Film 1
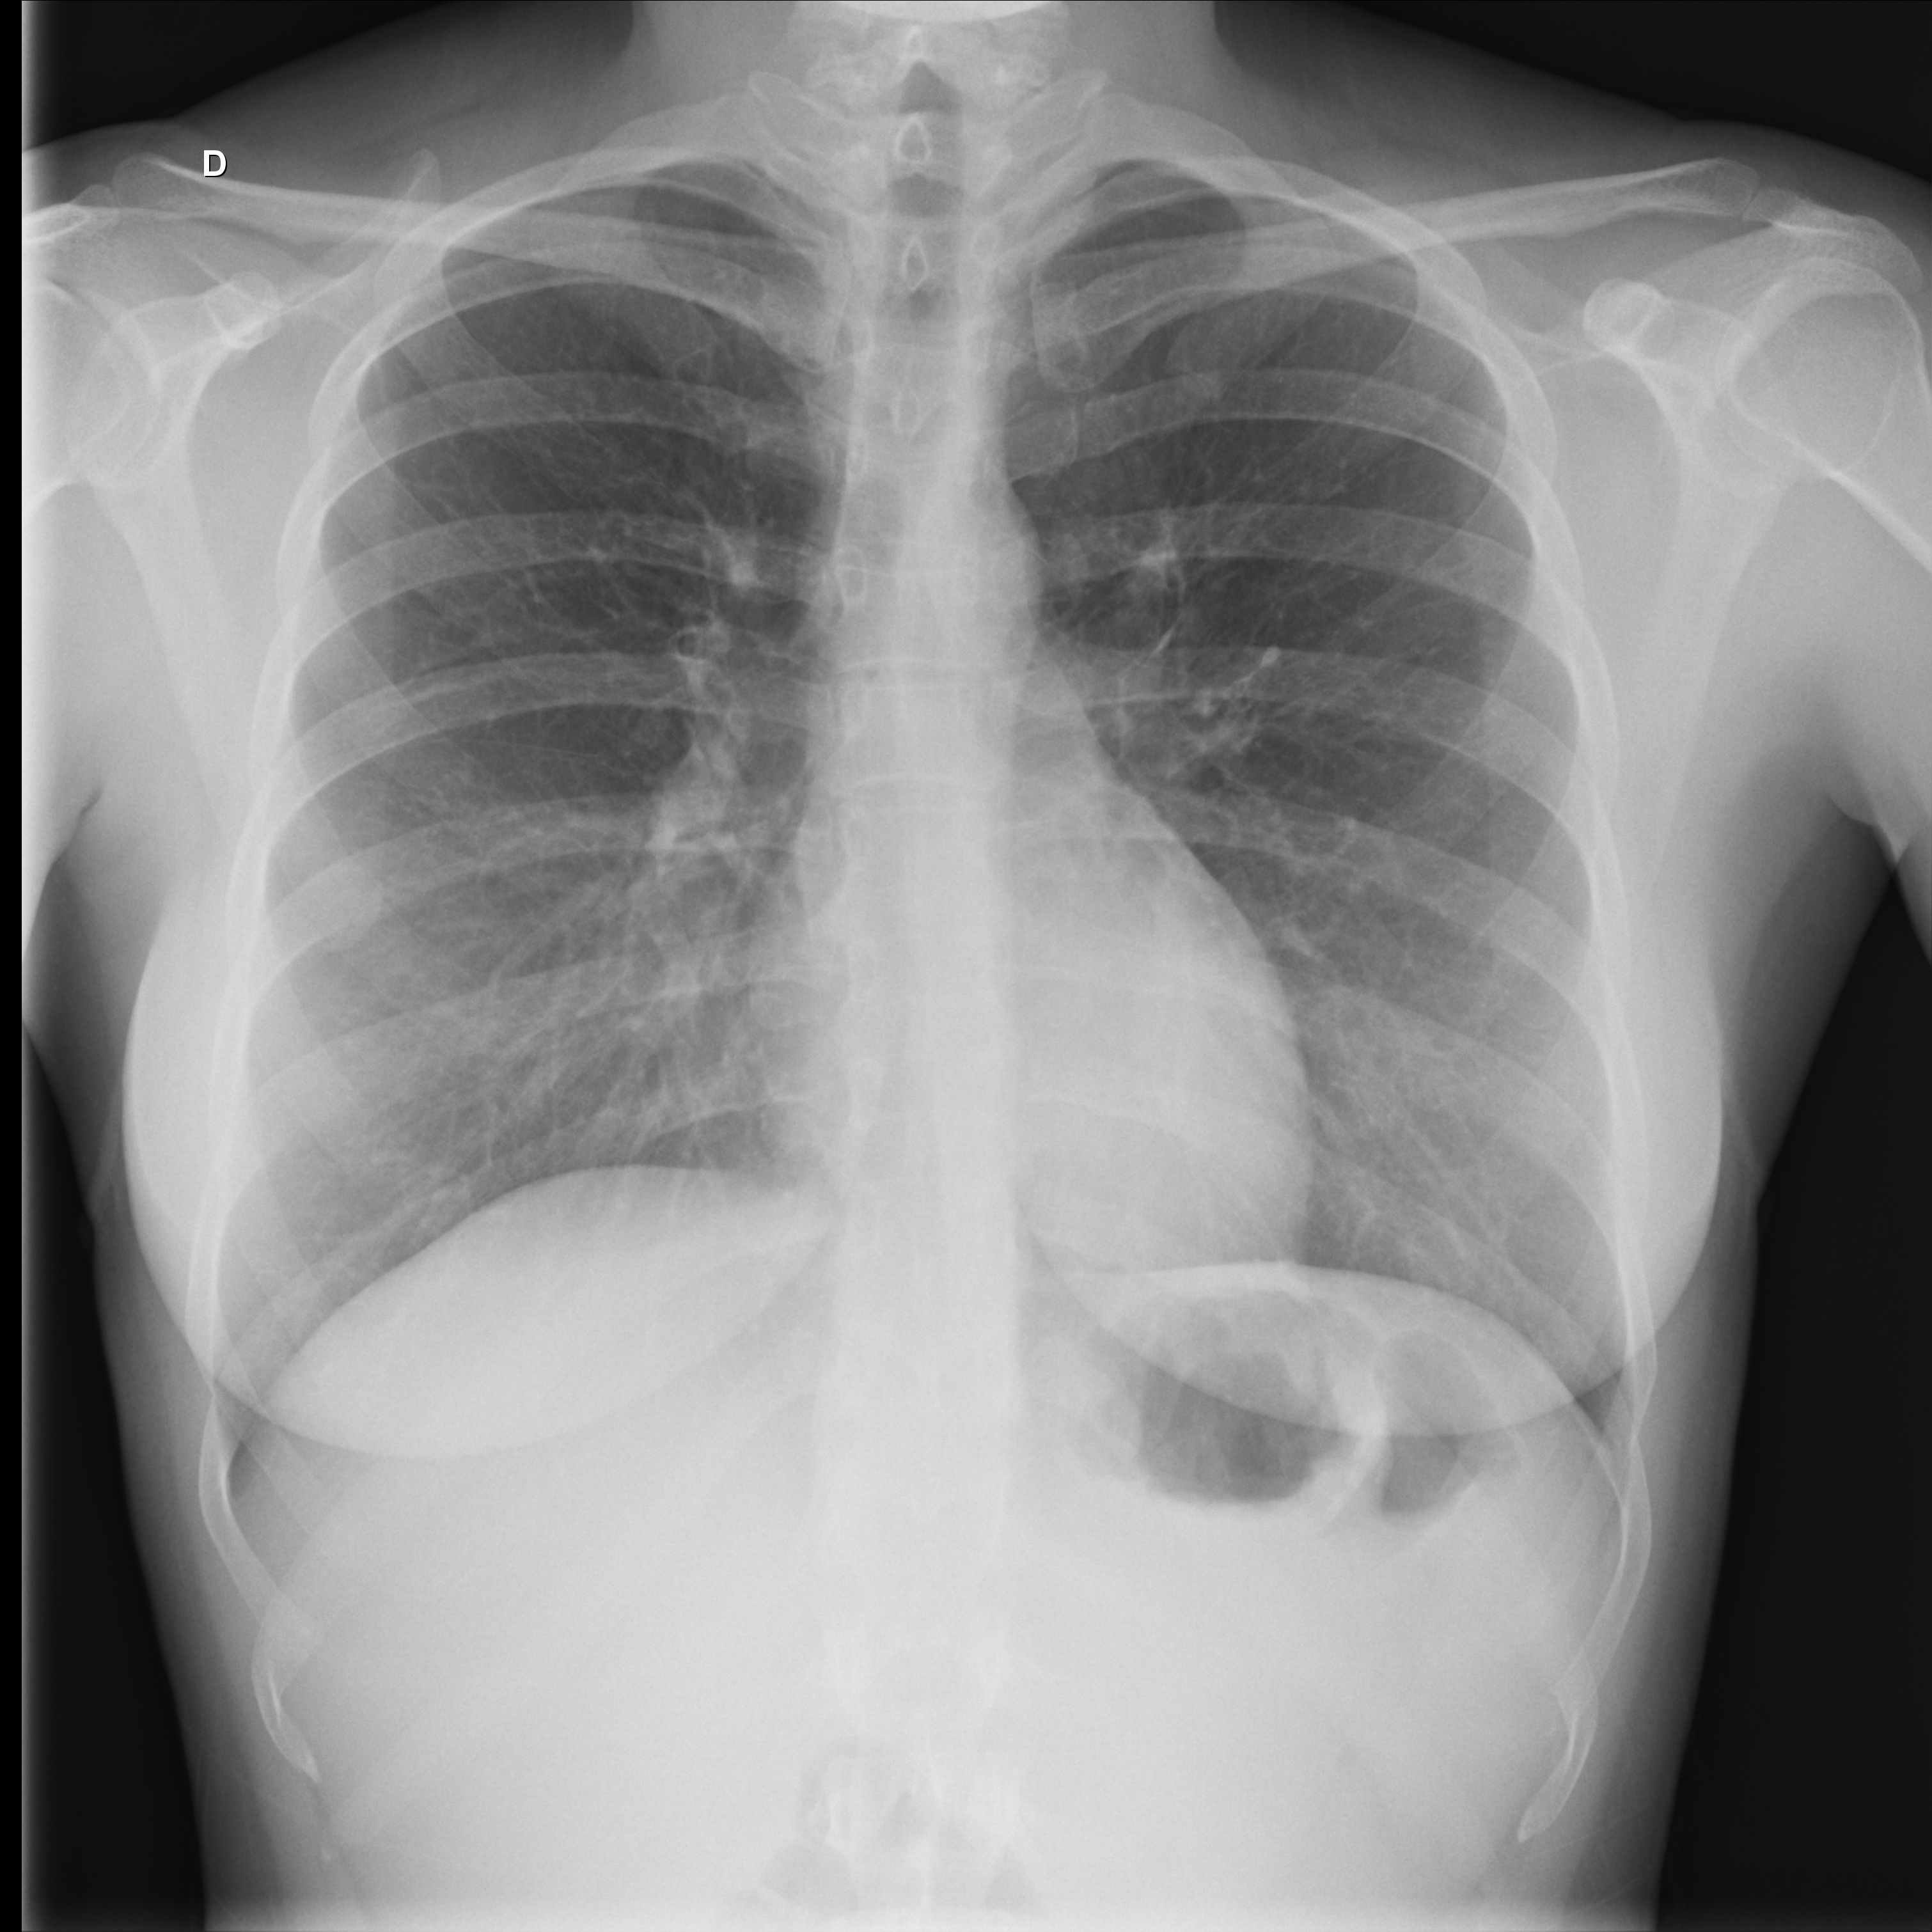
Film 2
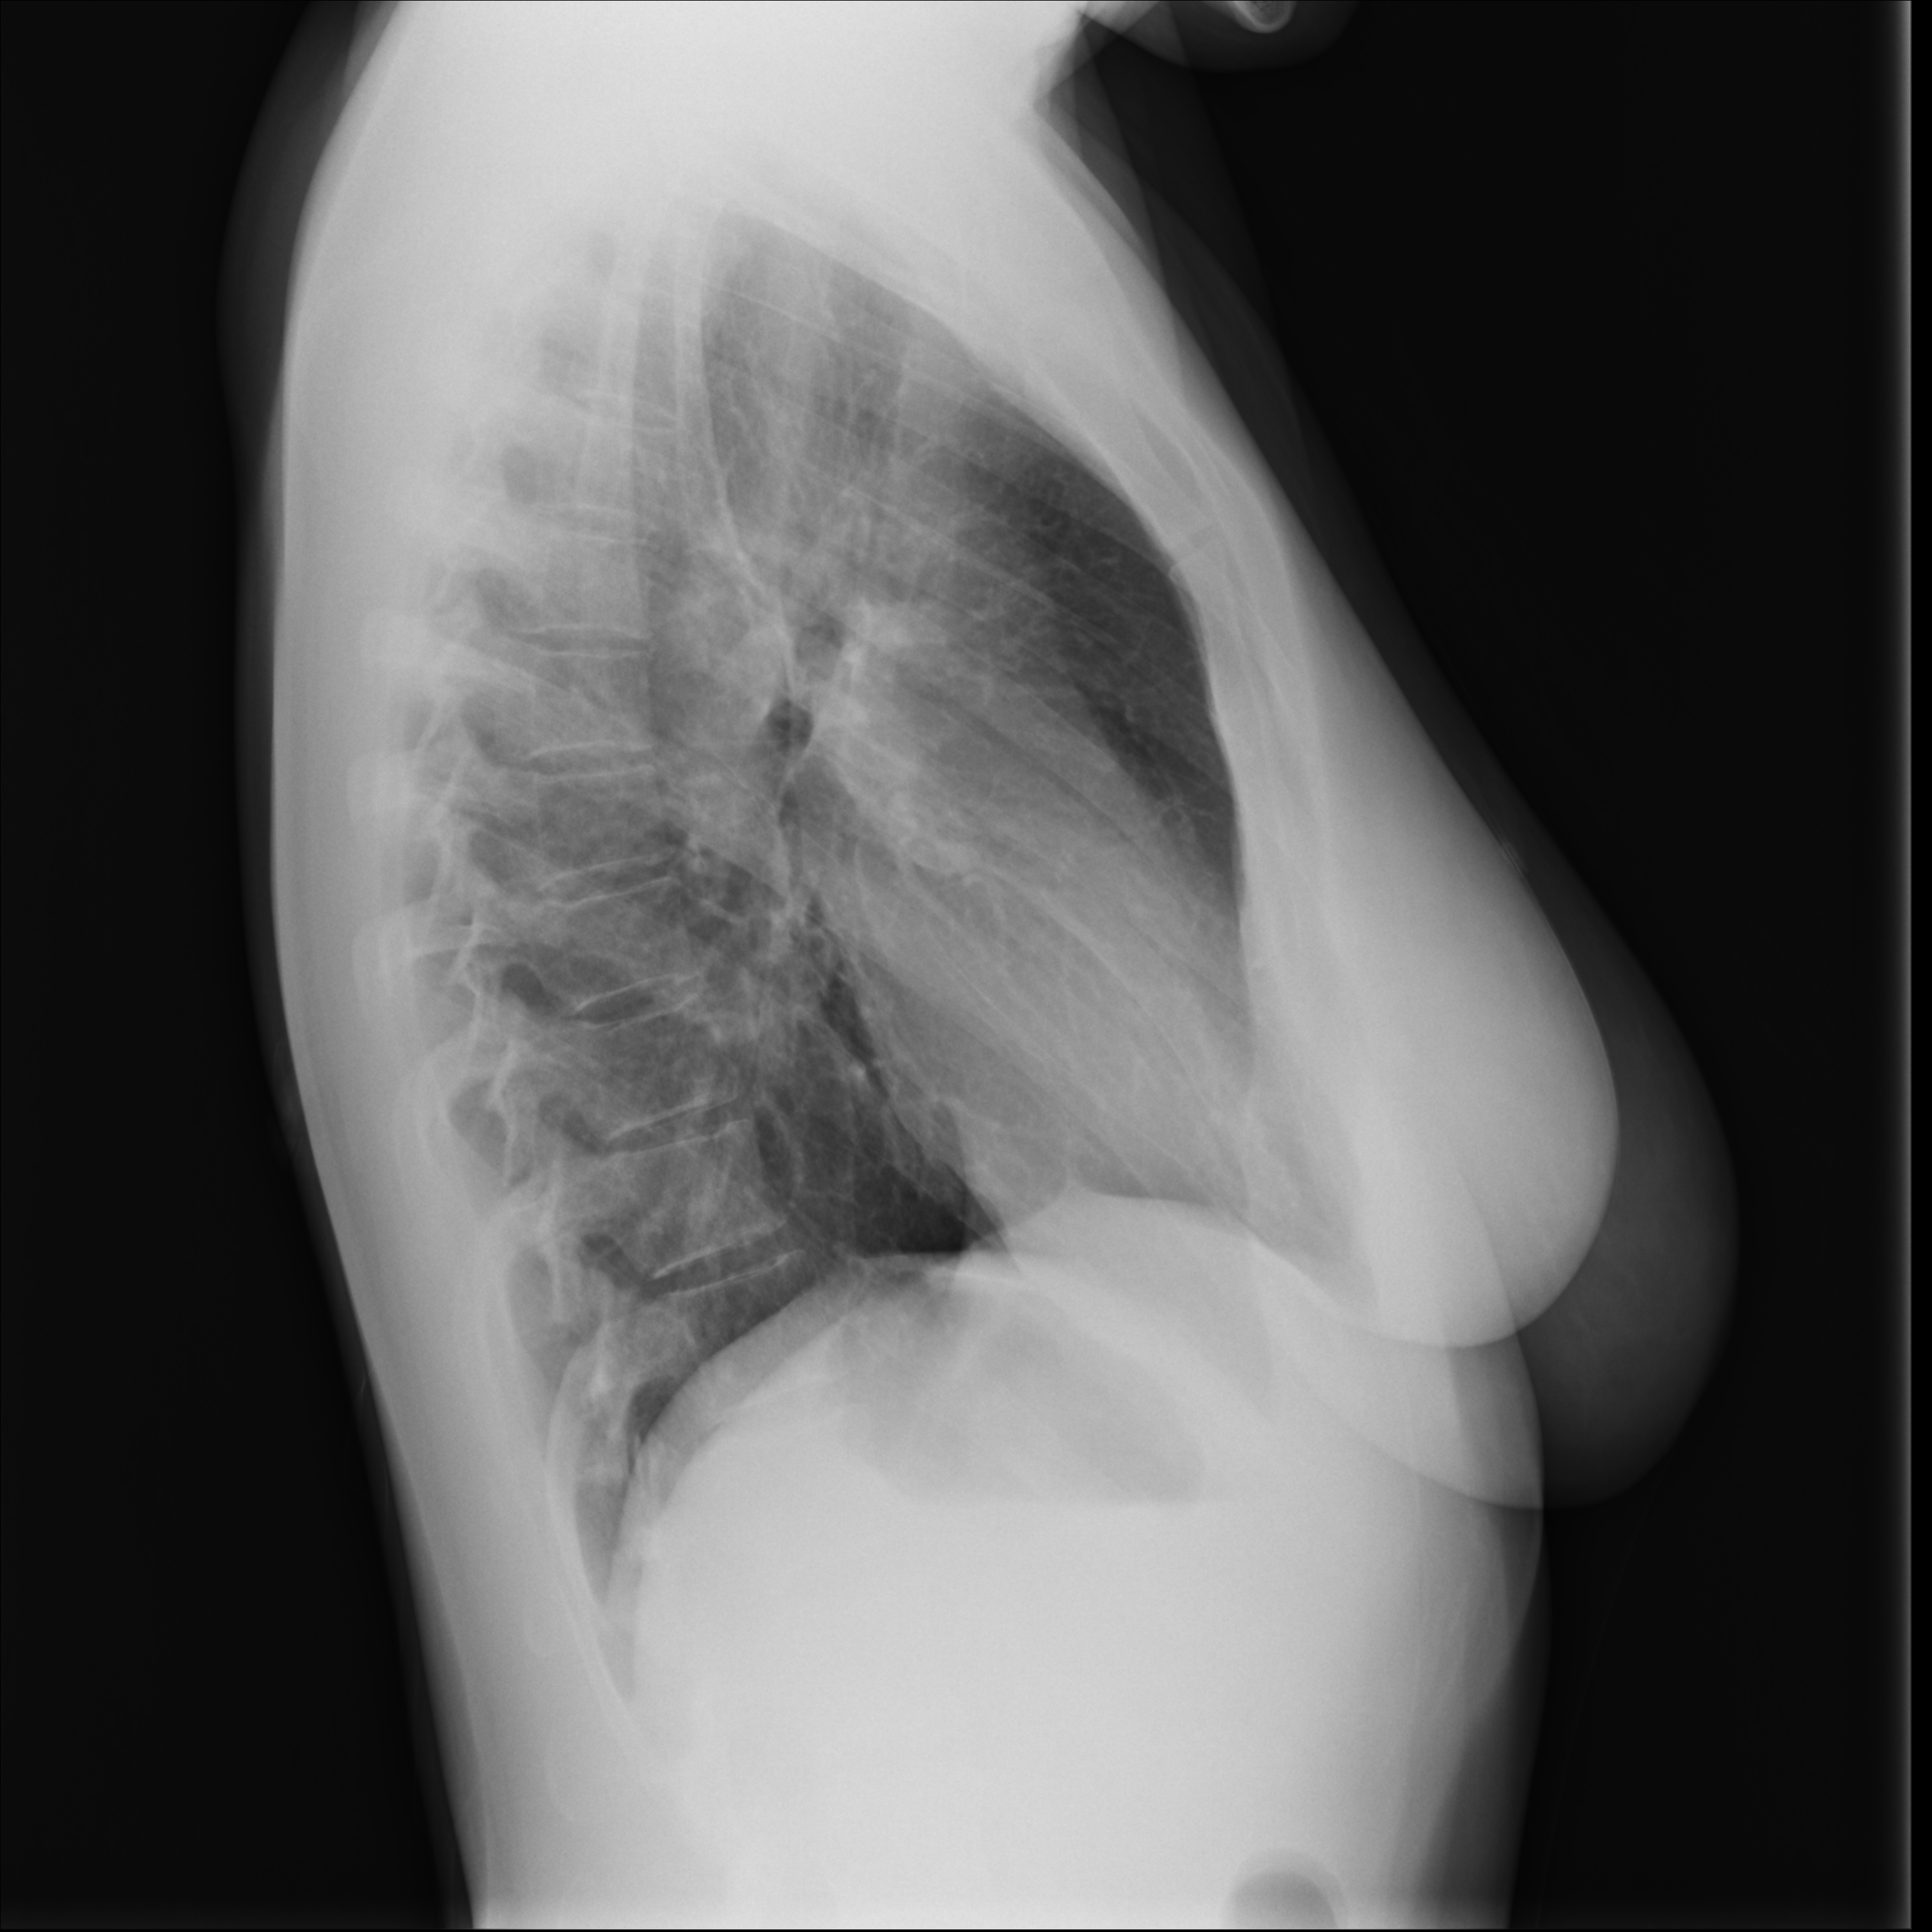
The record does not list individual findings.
Chest X-ray, two images: PA (Film 1), lateral (Film 2).
The nasopharyngeal swab was negative for SARS-CoV-2.
No apparent lung pathology was recorded.